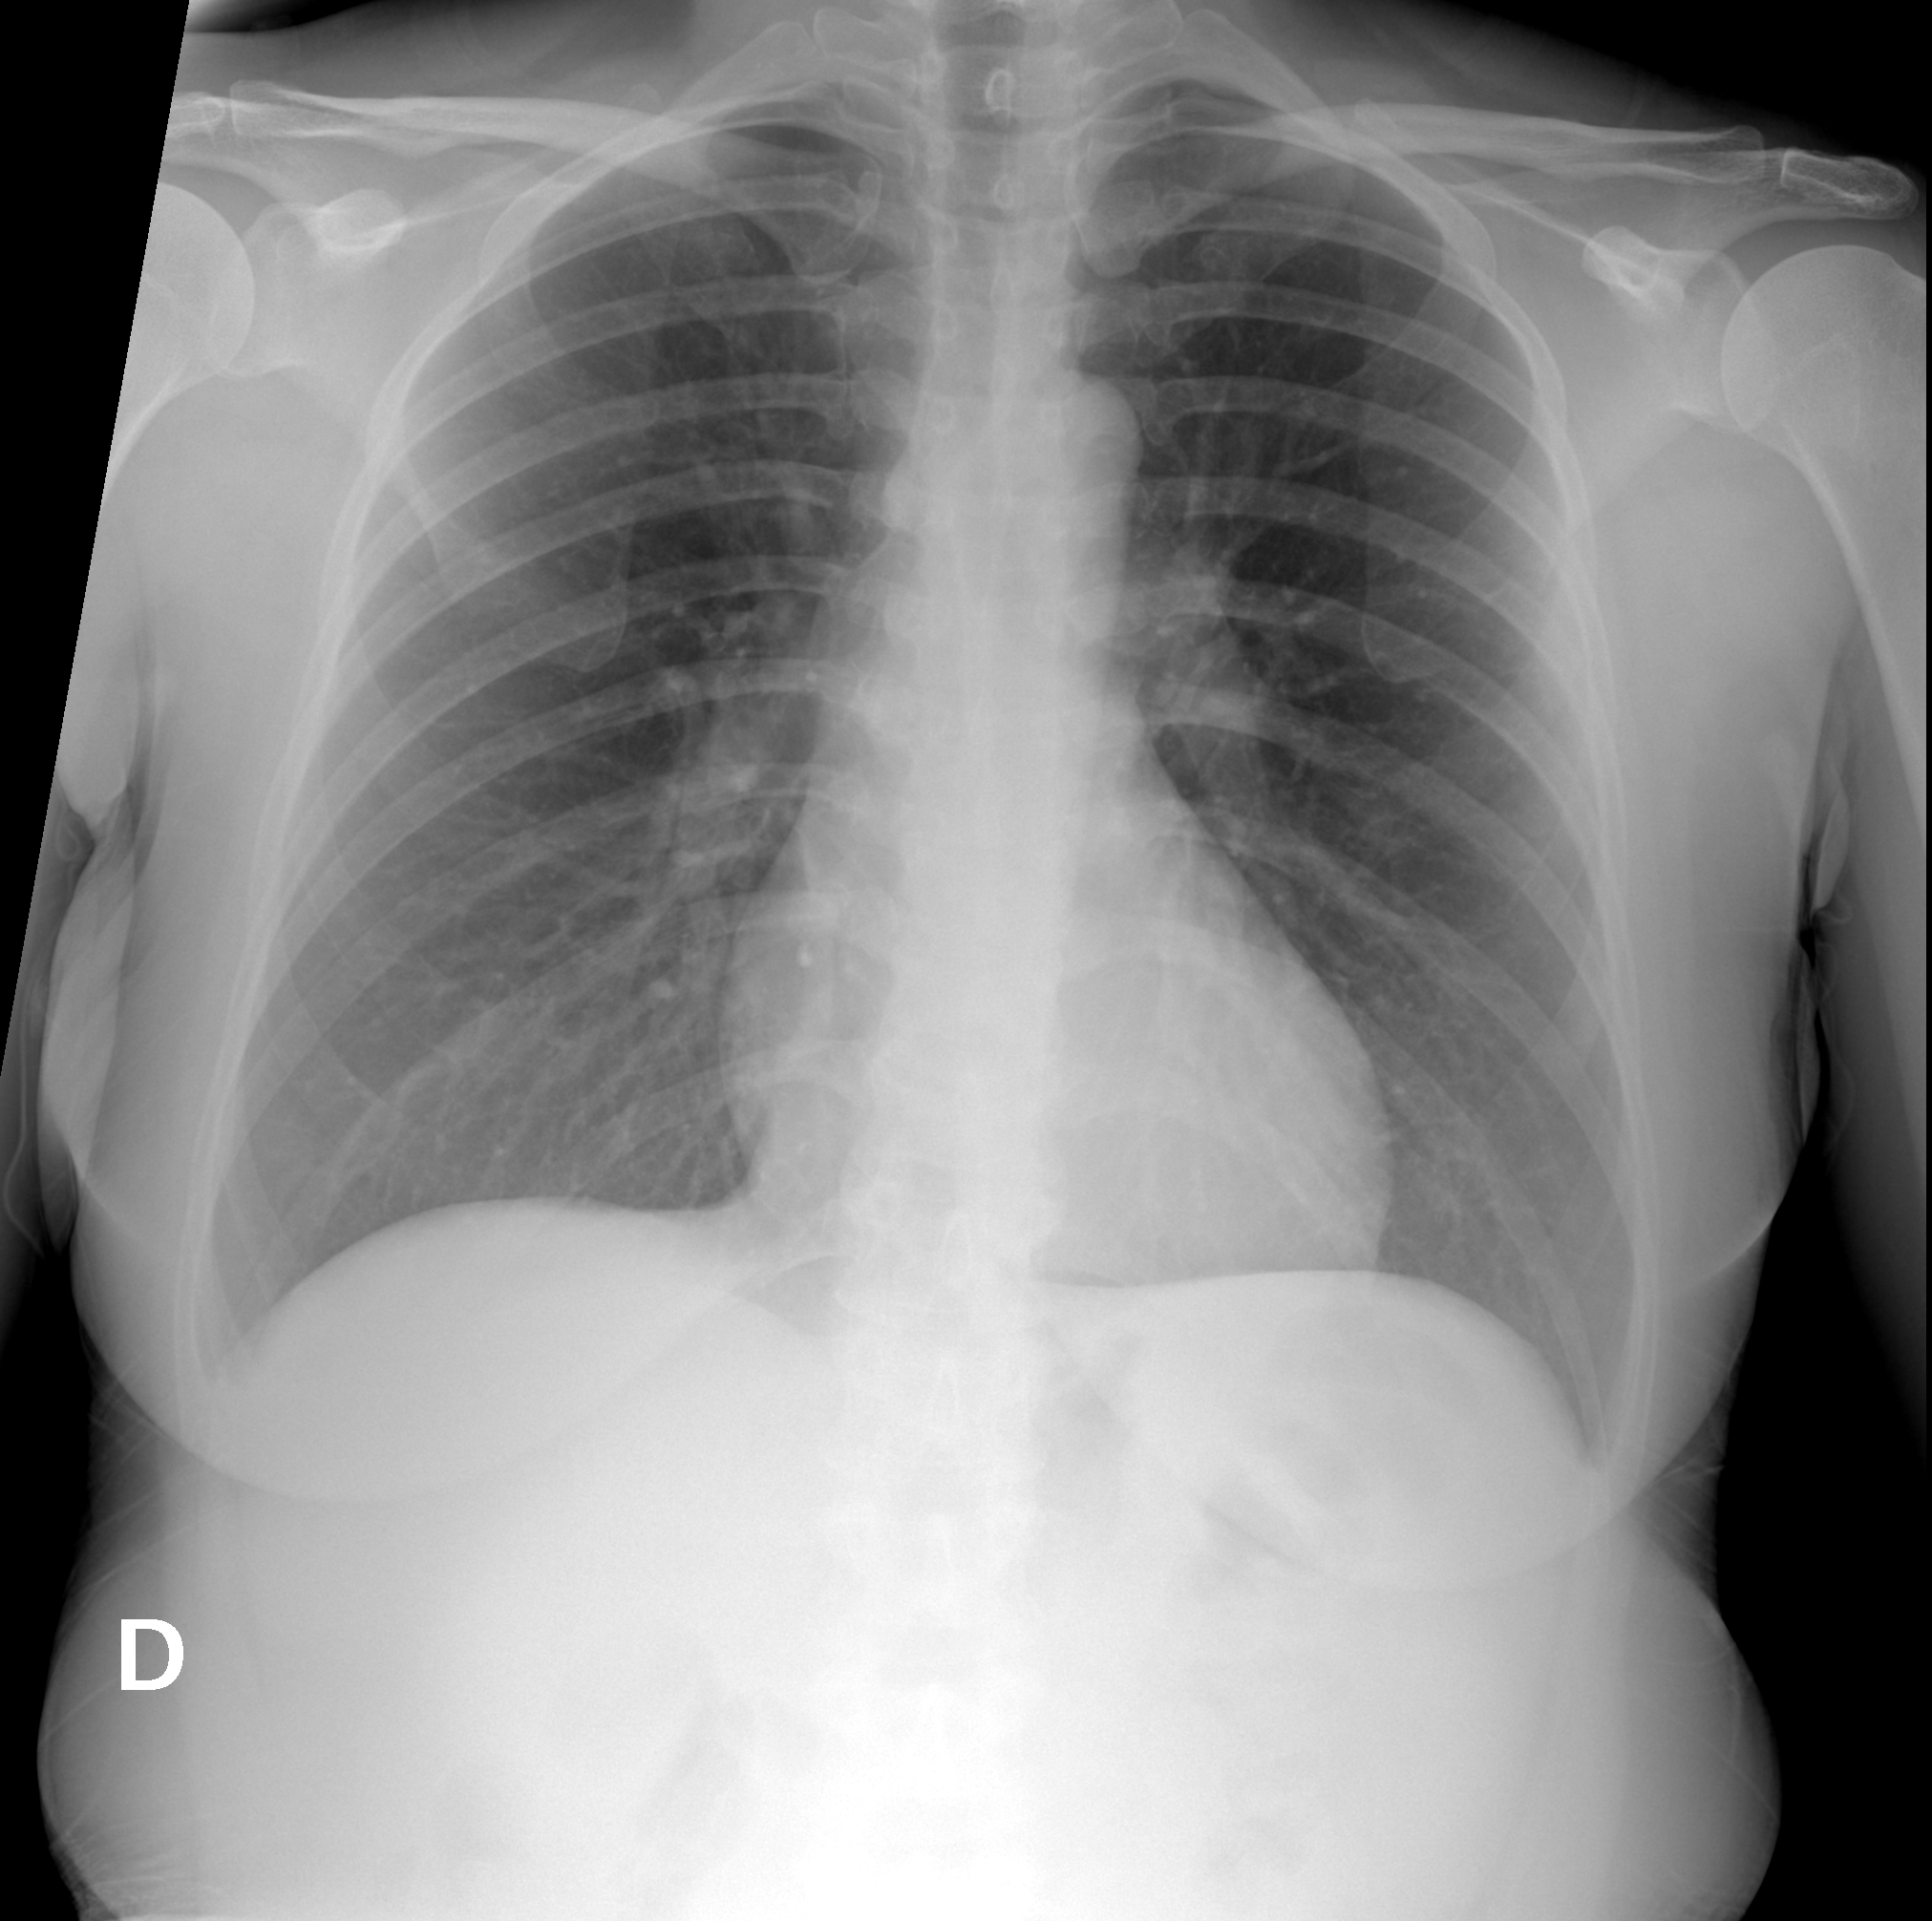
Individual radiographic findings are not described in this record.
Chest radiograph.
The patient's COVID-19 swab test came back positive.